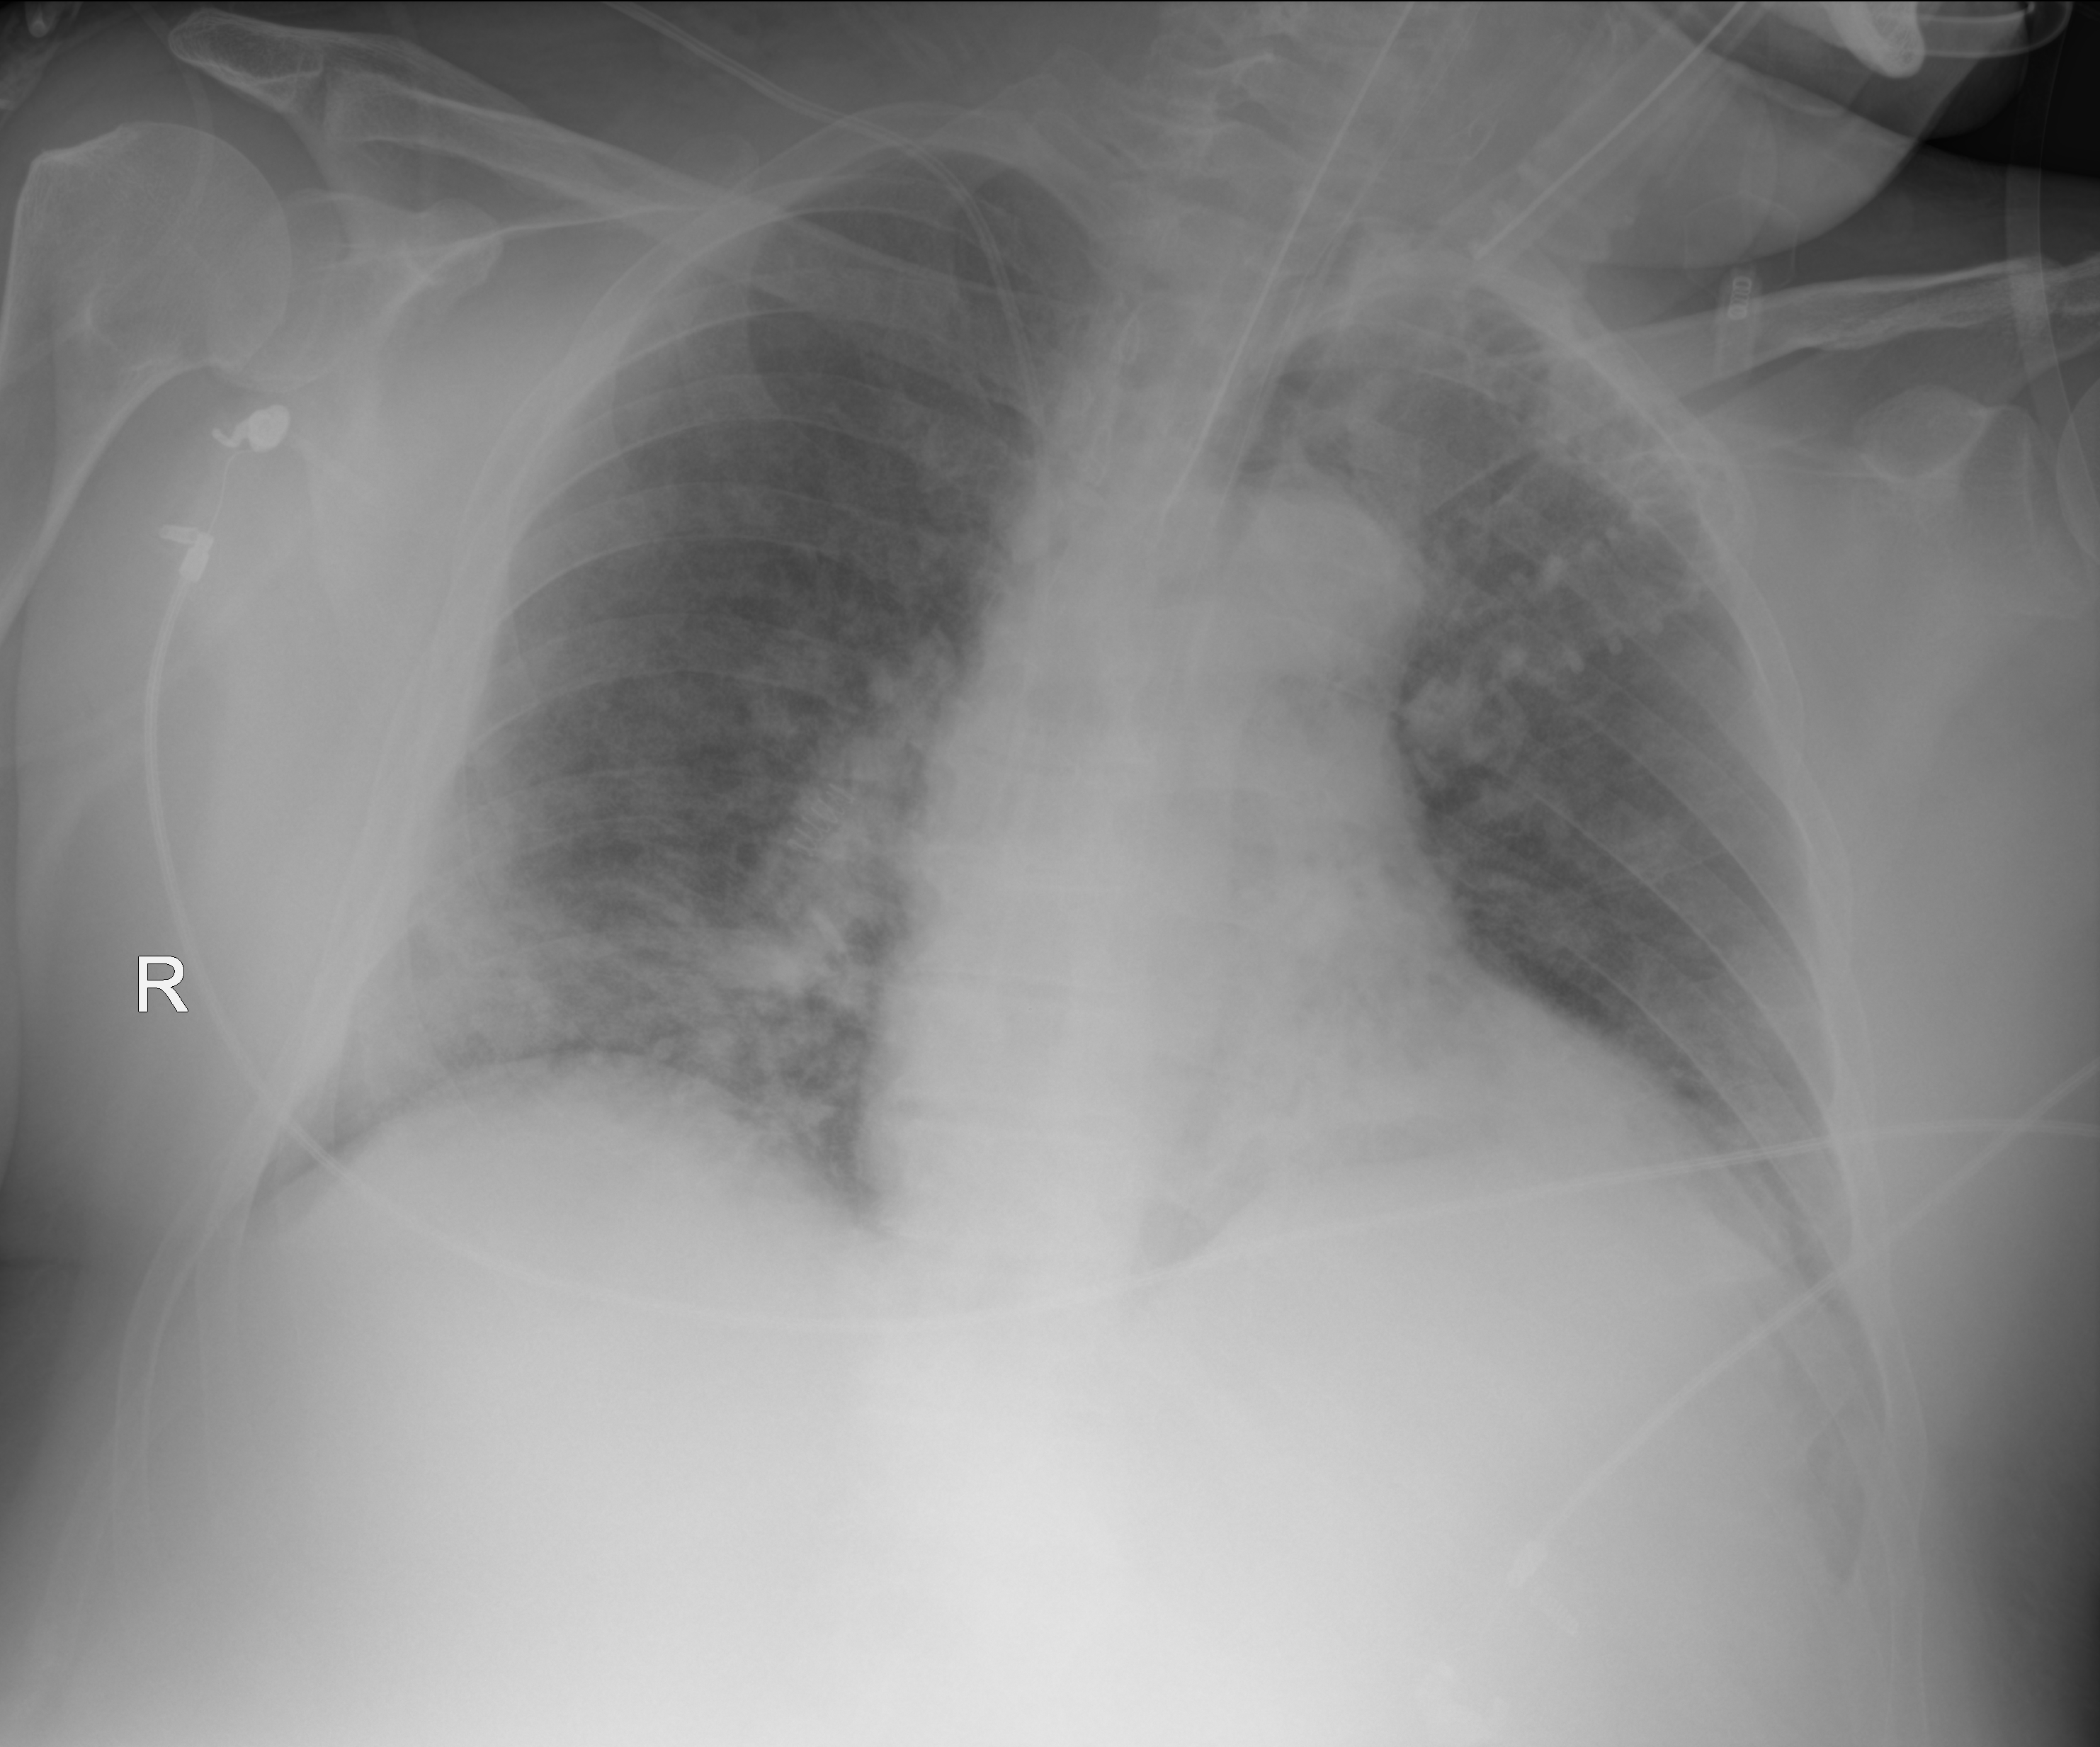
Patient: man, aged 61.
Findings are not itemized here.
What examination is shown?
Examination: chest radiograph, single AP view.
Laboratory testing of a nasopharyngeal swab was positive for SARS-CoV-2.